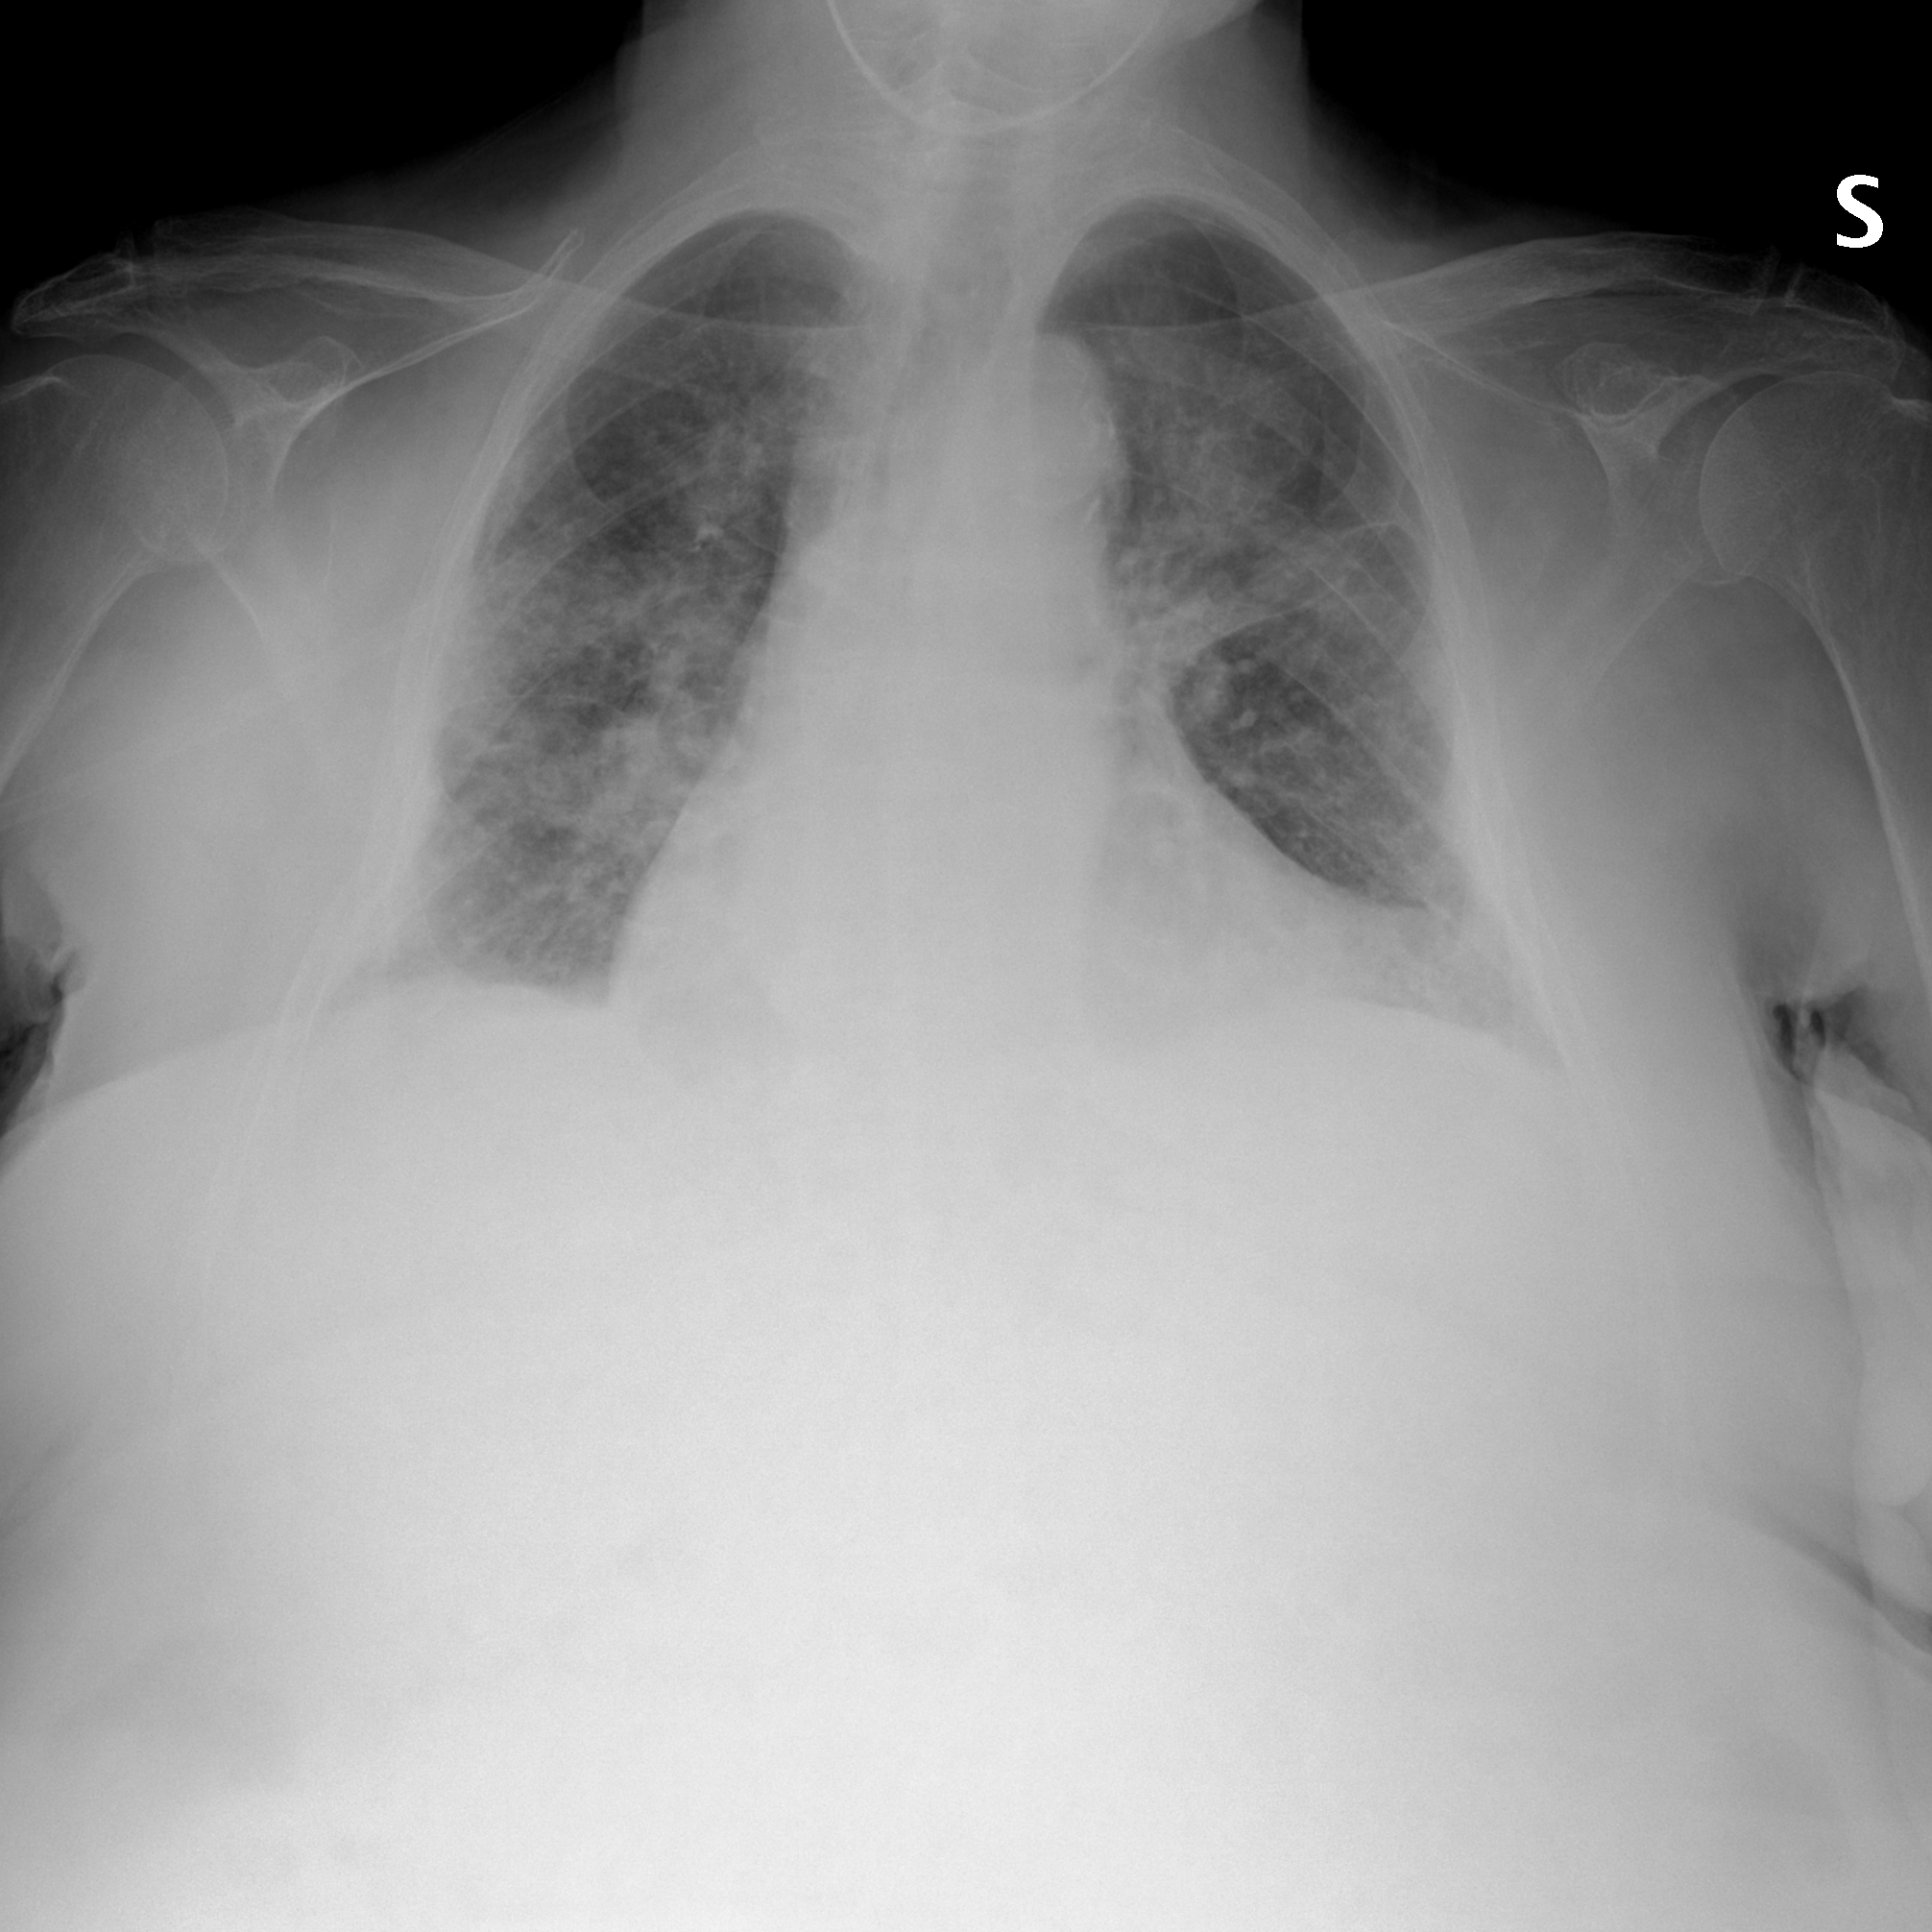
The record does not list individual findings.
Examination: chest radiograph
Projection: AP
COVID-19 swab: positive